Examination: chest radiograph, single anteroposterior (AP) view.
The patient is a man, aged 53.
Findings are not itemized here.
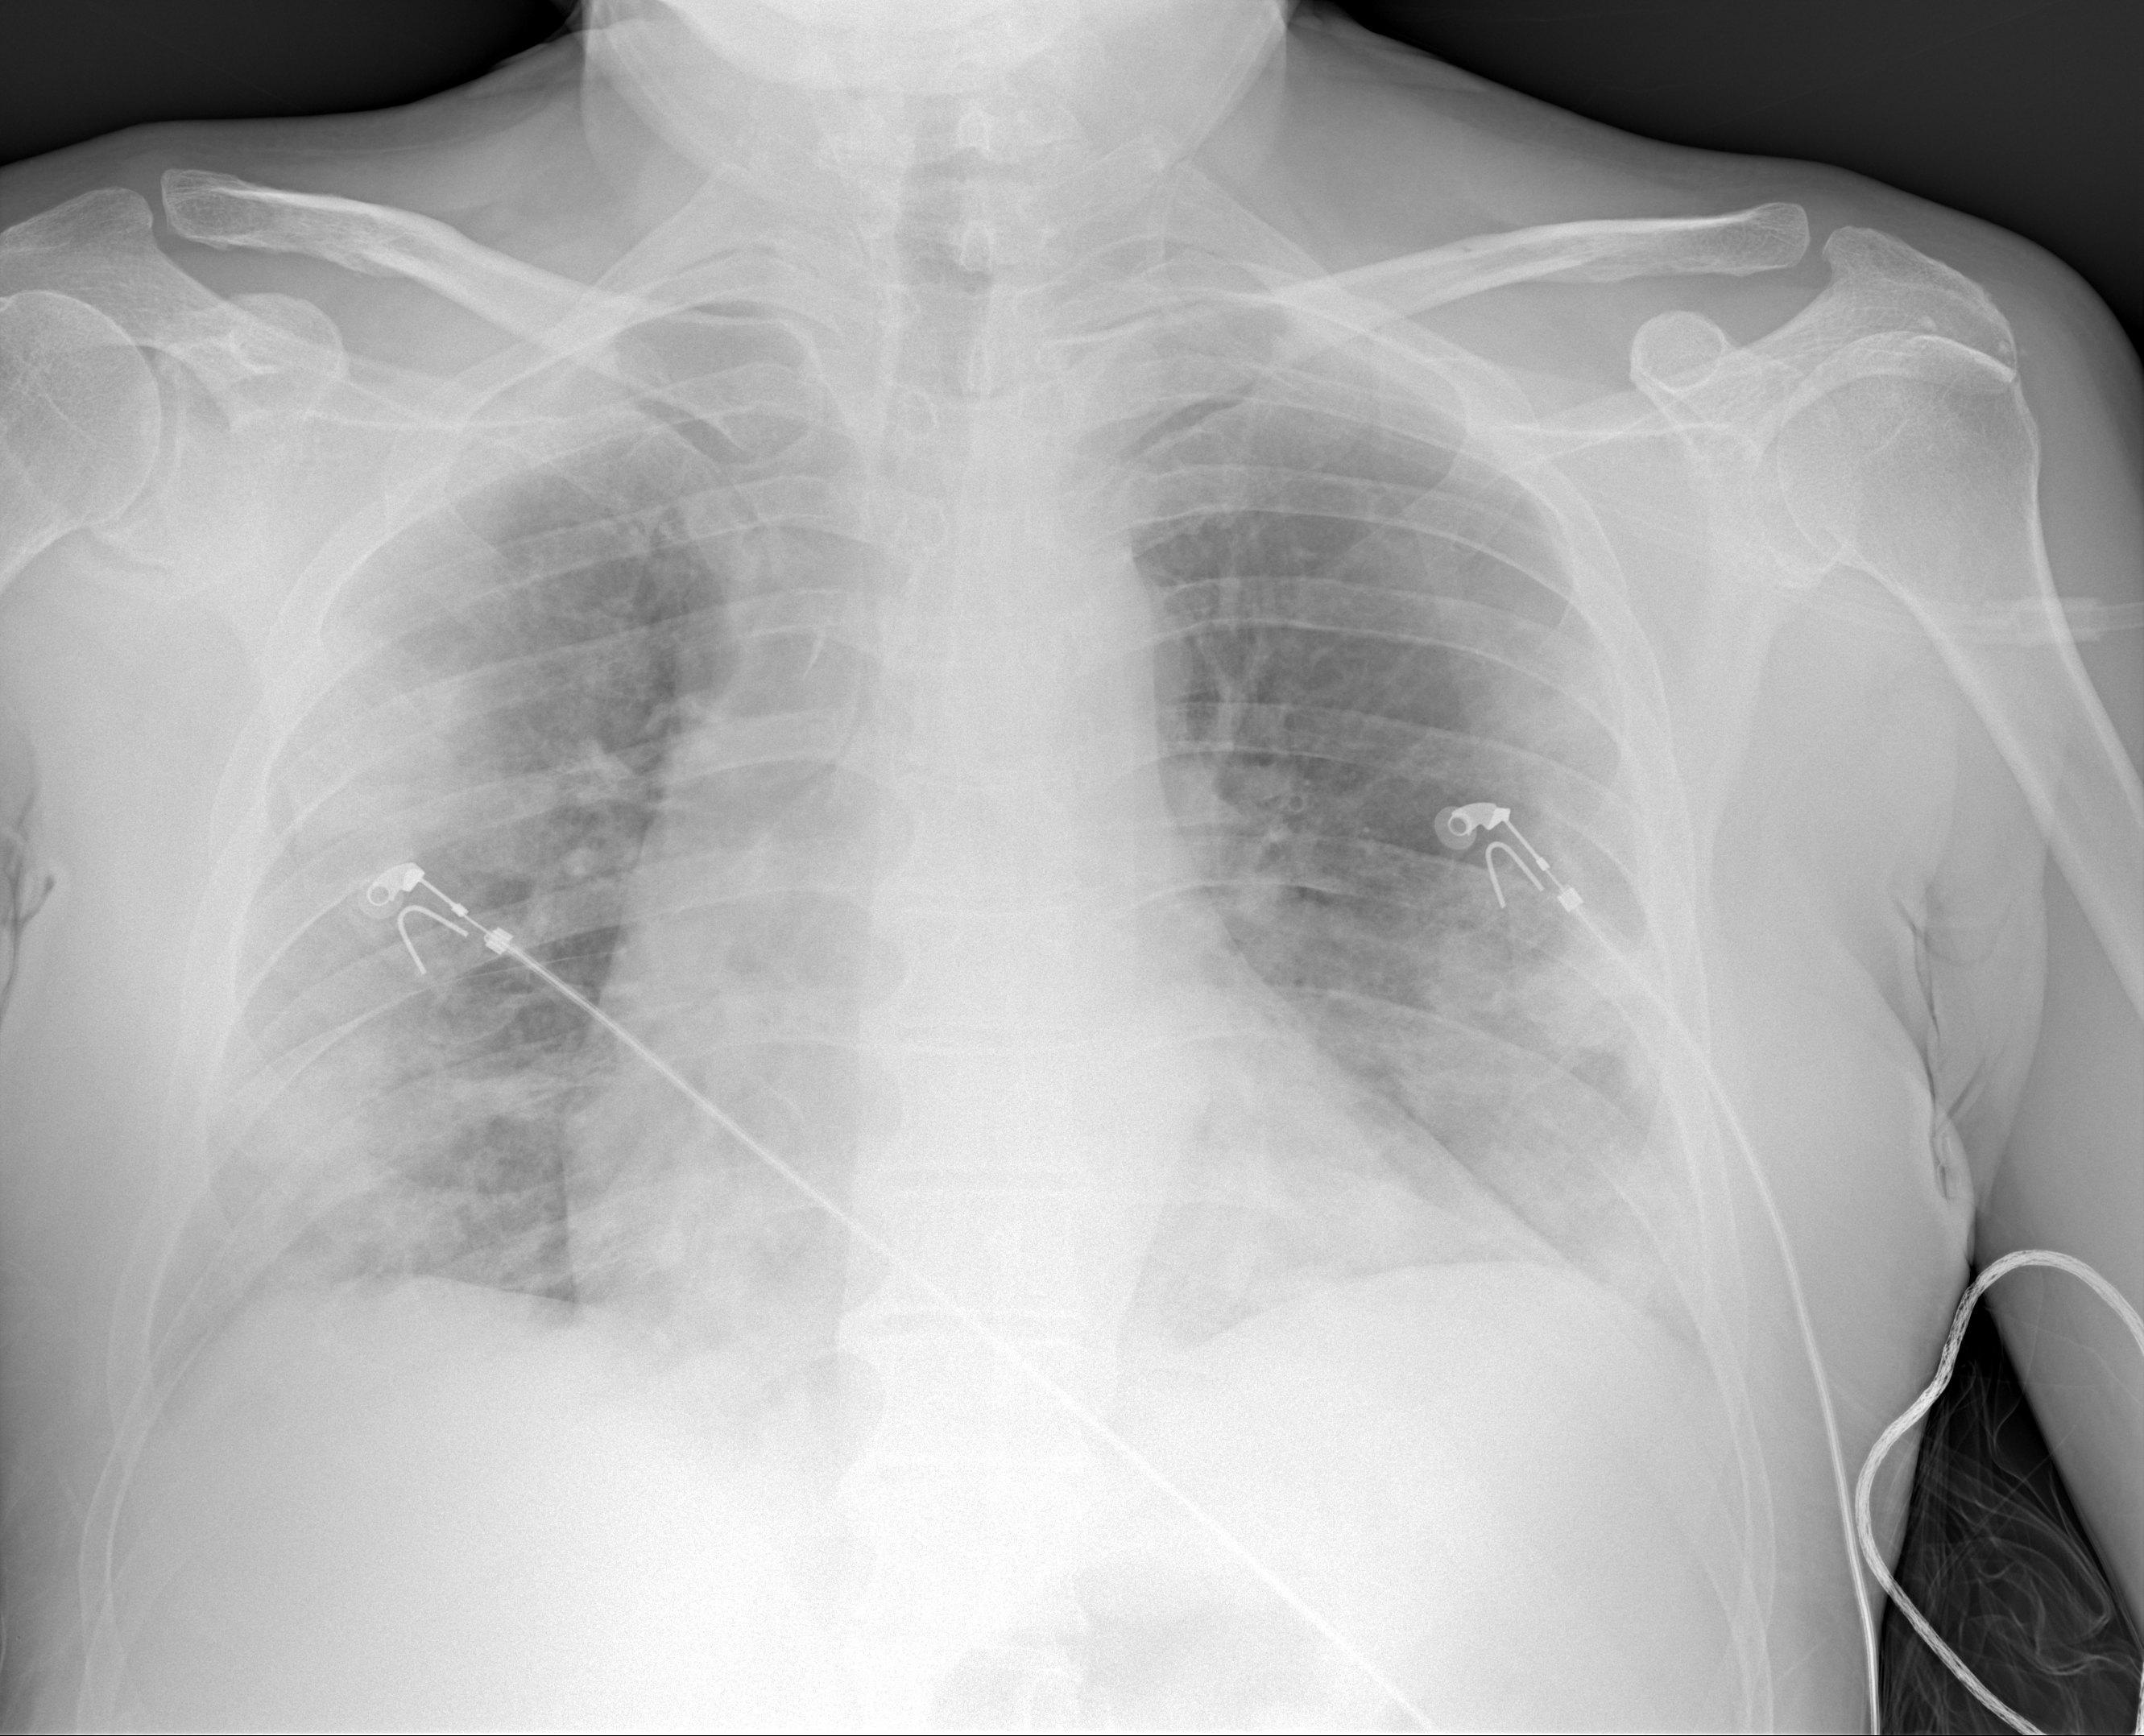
A radiological abnormality was recorded on review by radiologists.
The patient tested positive for COVID-19 on a nasopharyngeal swab.